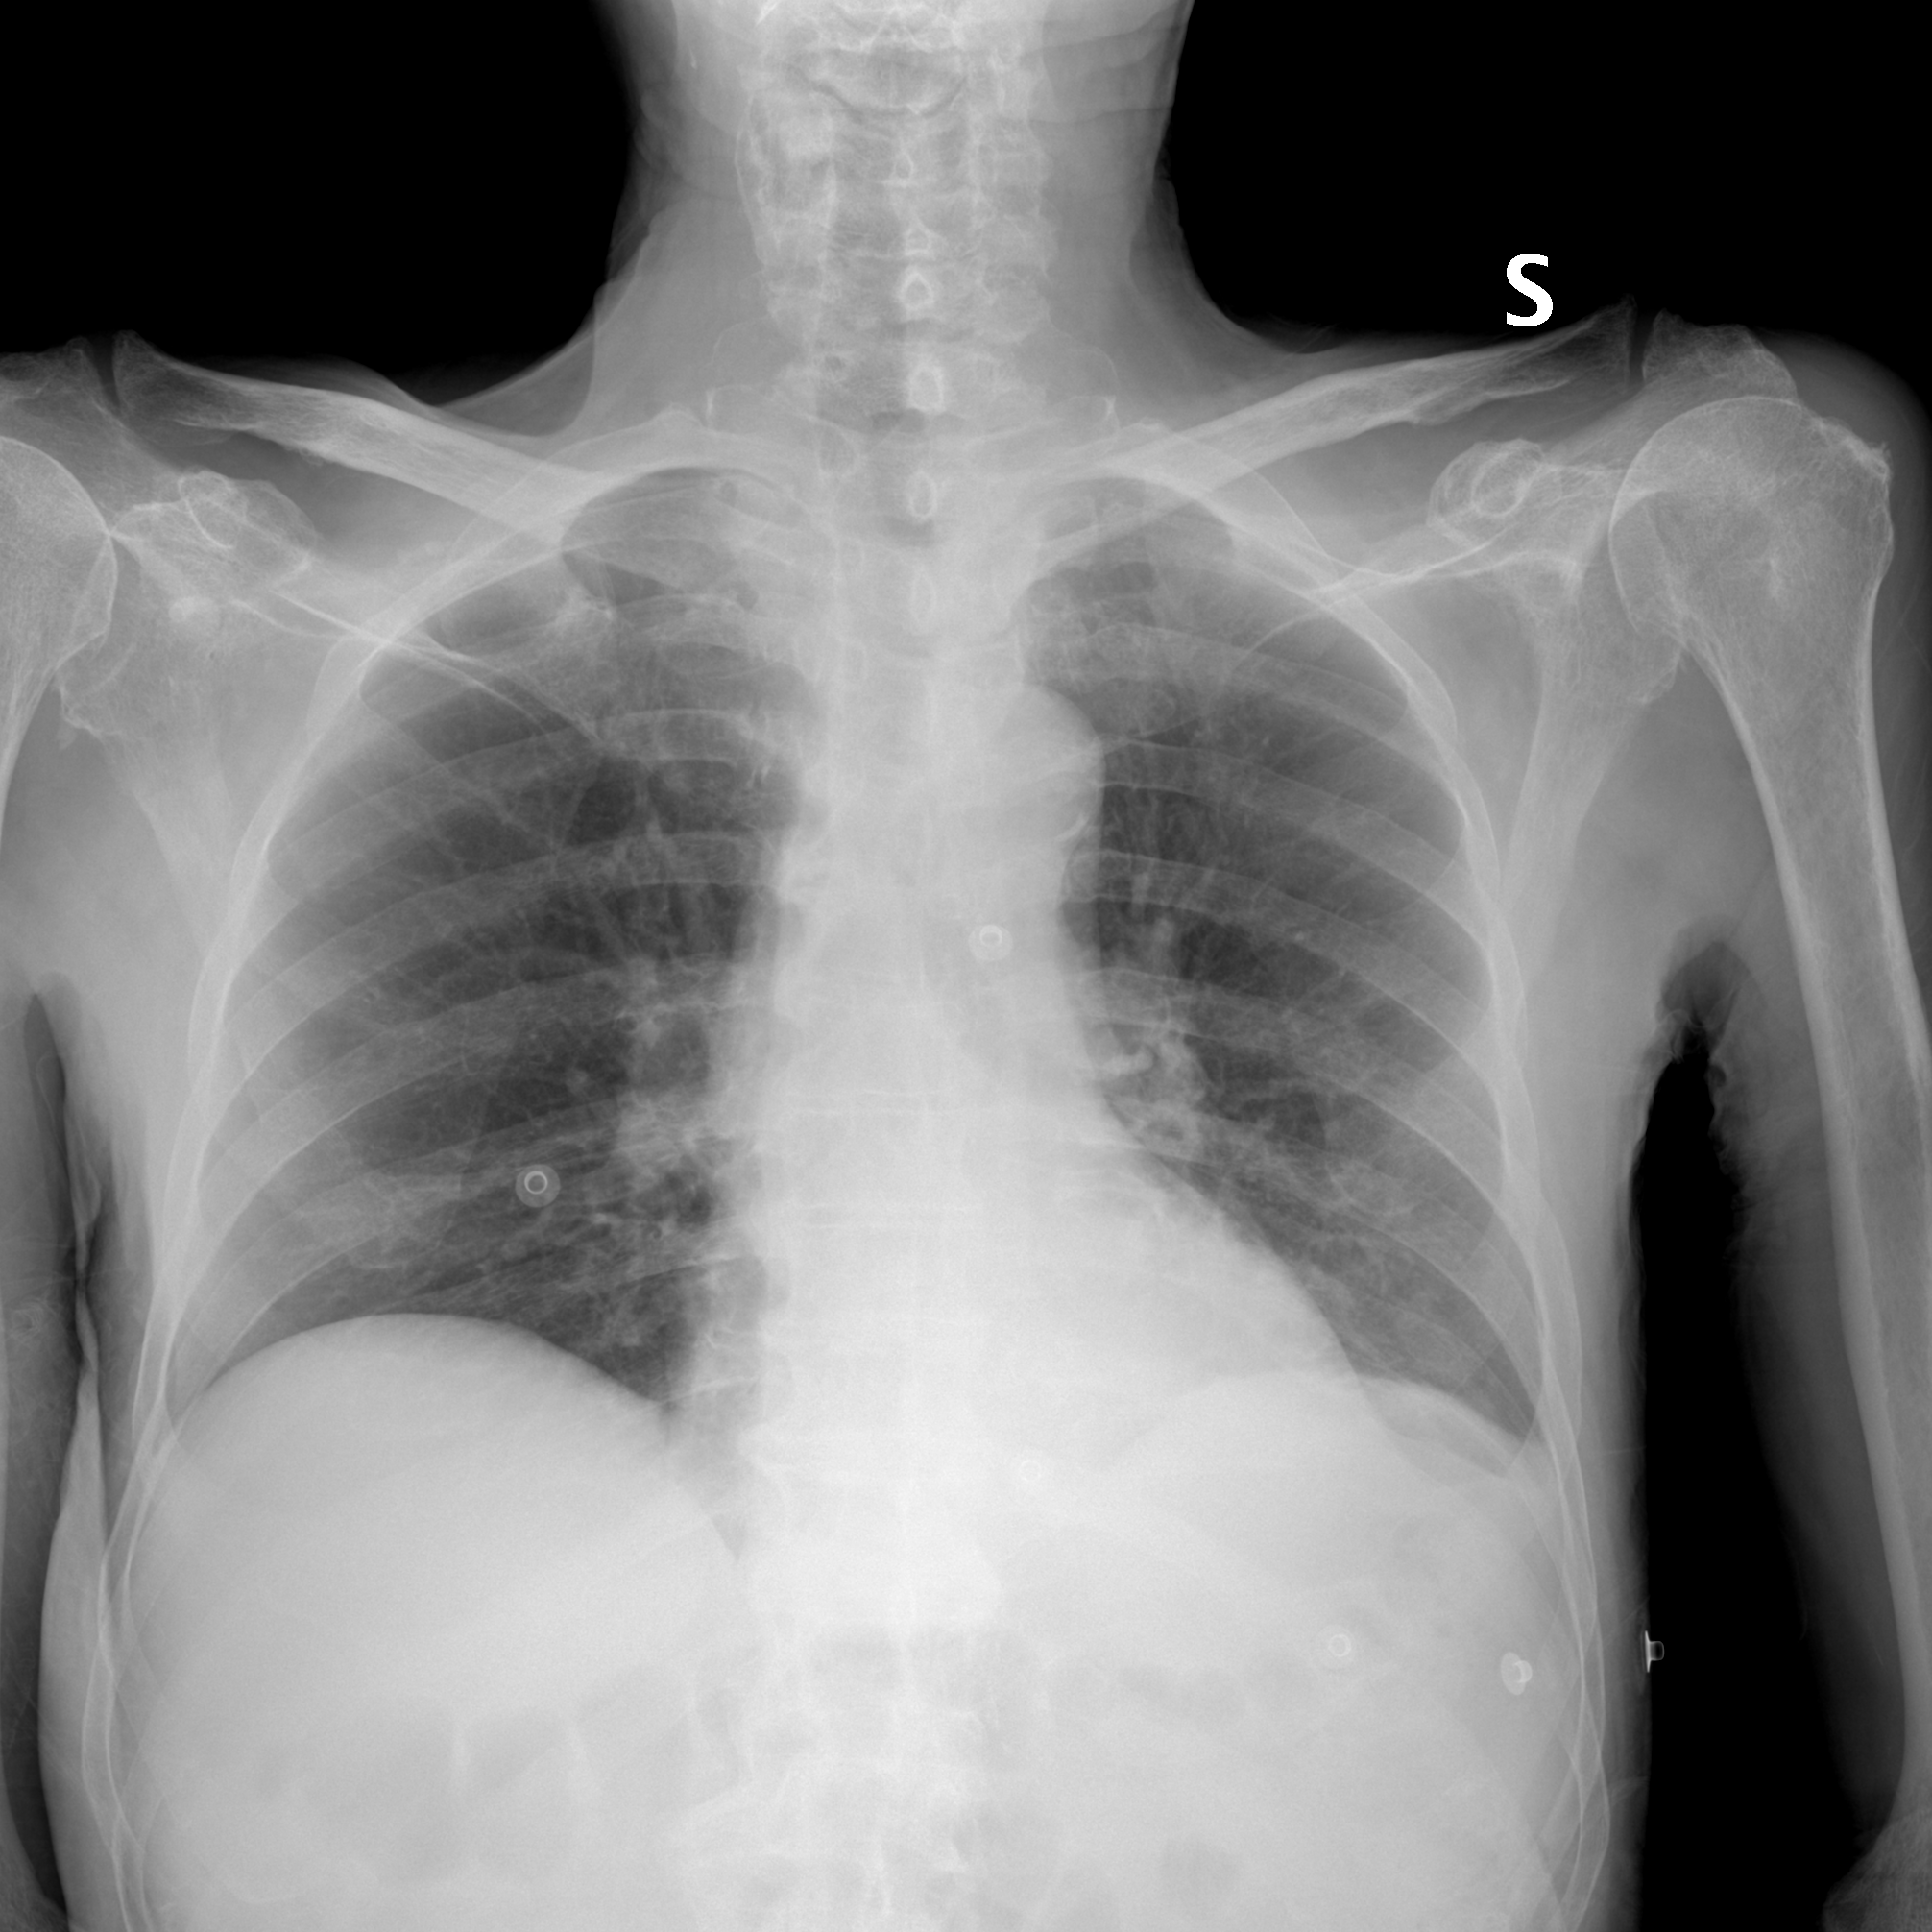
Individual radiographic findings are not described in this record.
Examination: chest radiograph, single AP view.
Laboratory testing of a nasopharyngeal swab was positive for SARS-CoV-2.